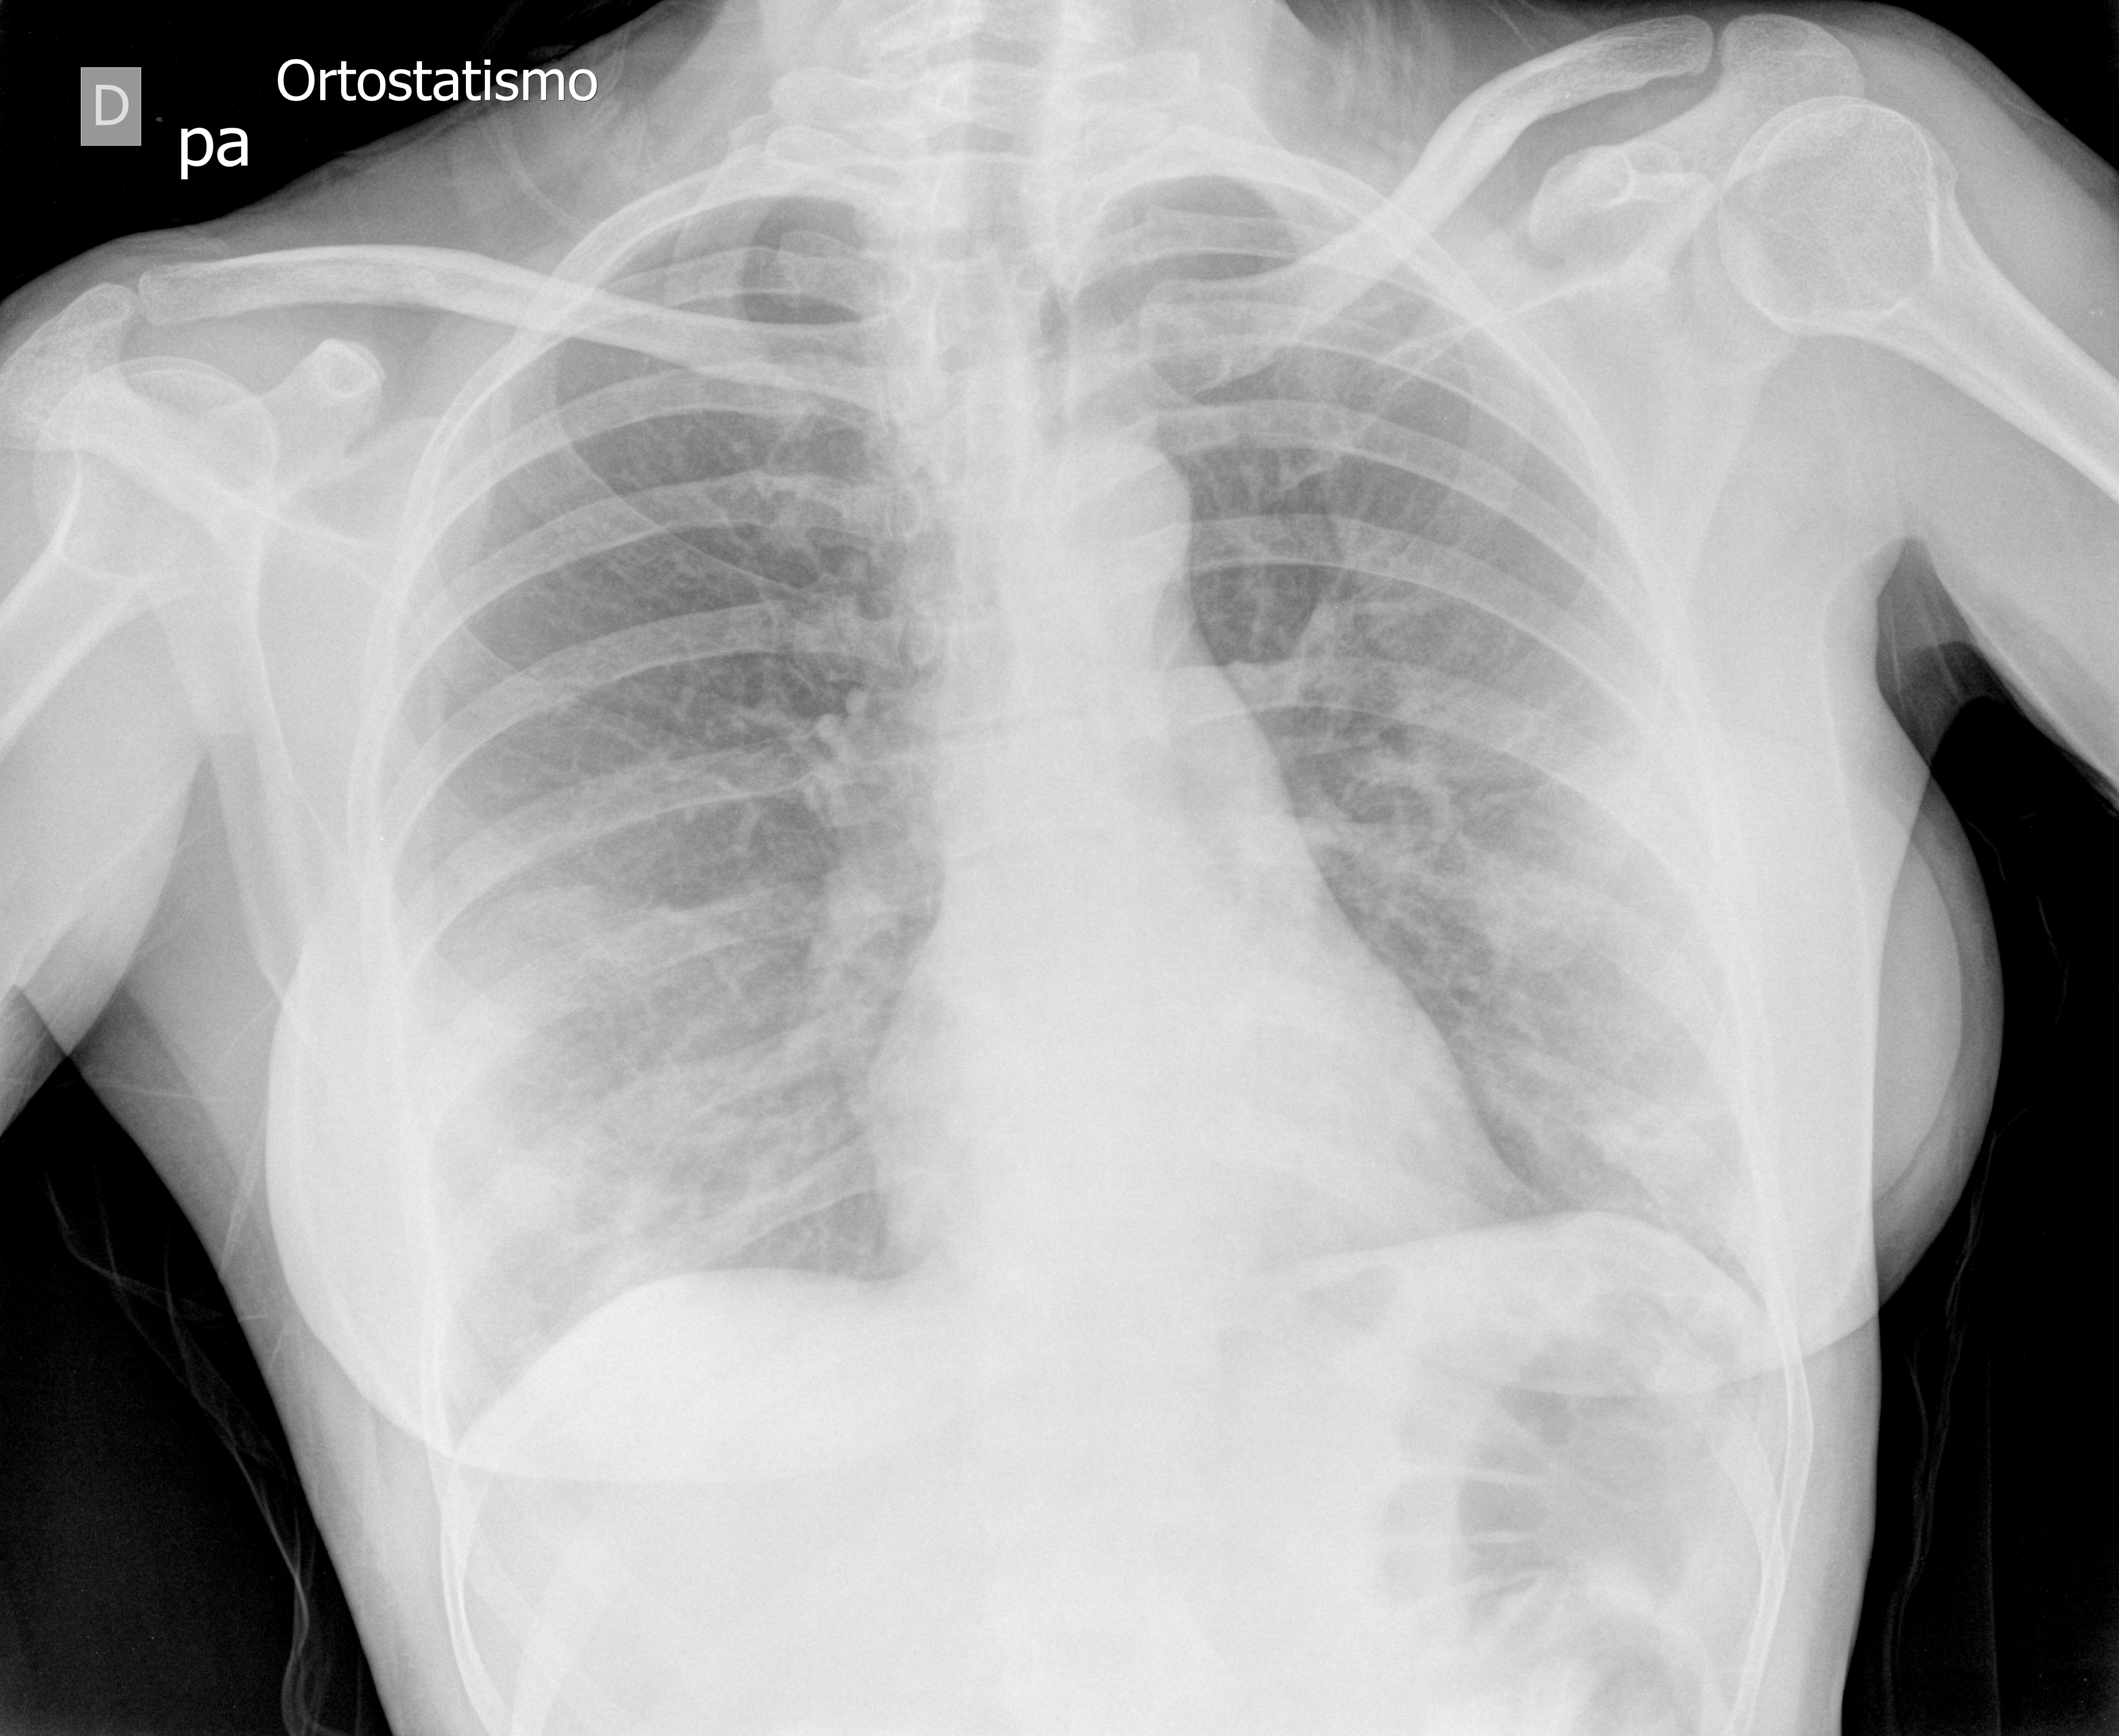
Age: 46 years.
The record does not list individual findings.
{"exam": "CXR", "projection": "PA (posteroanterior)", "sex": "female", "covid19_swab": "positive (virus detected)"}